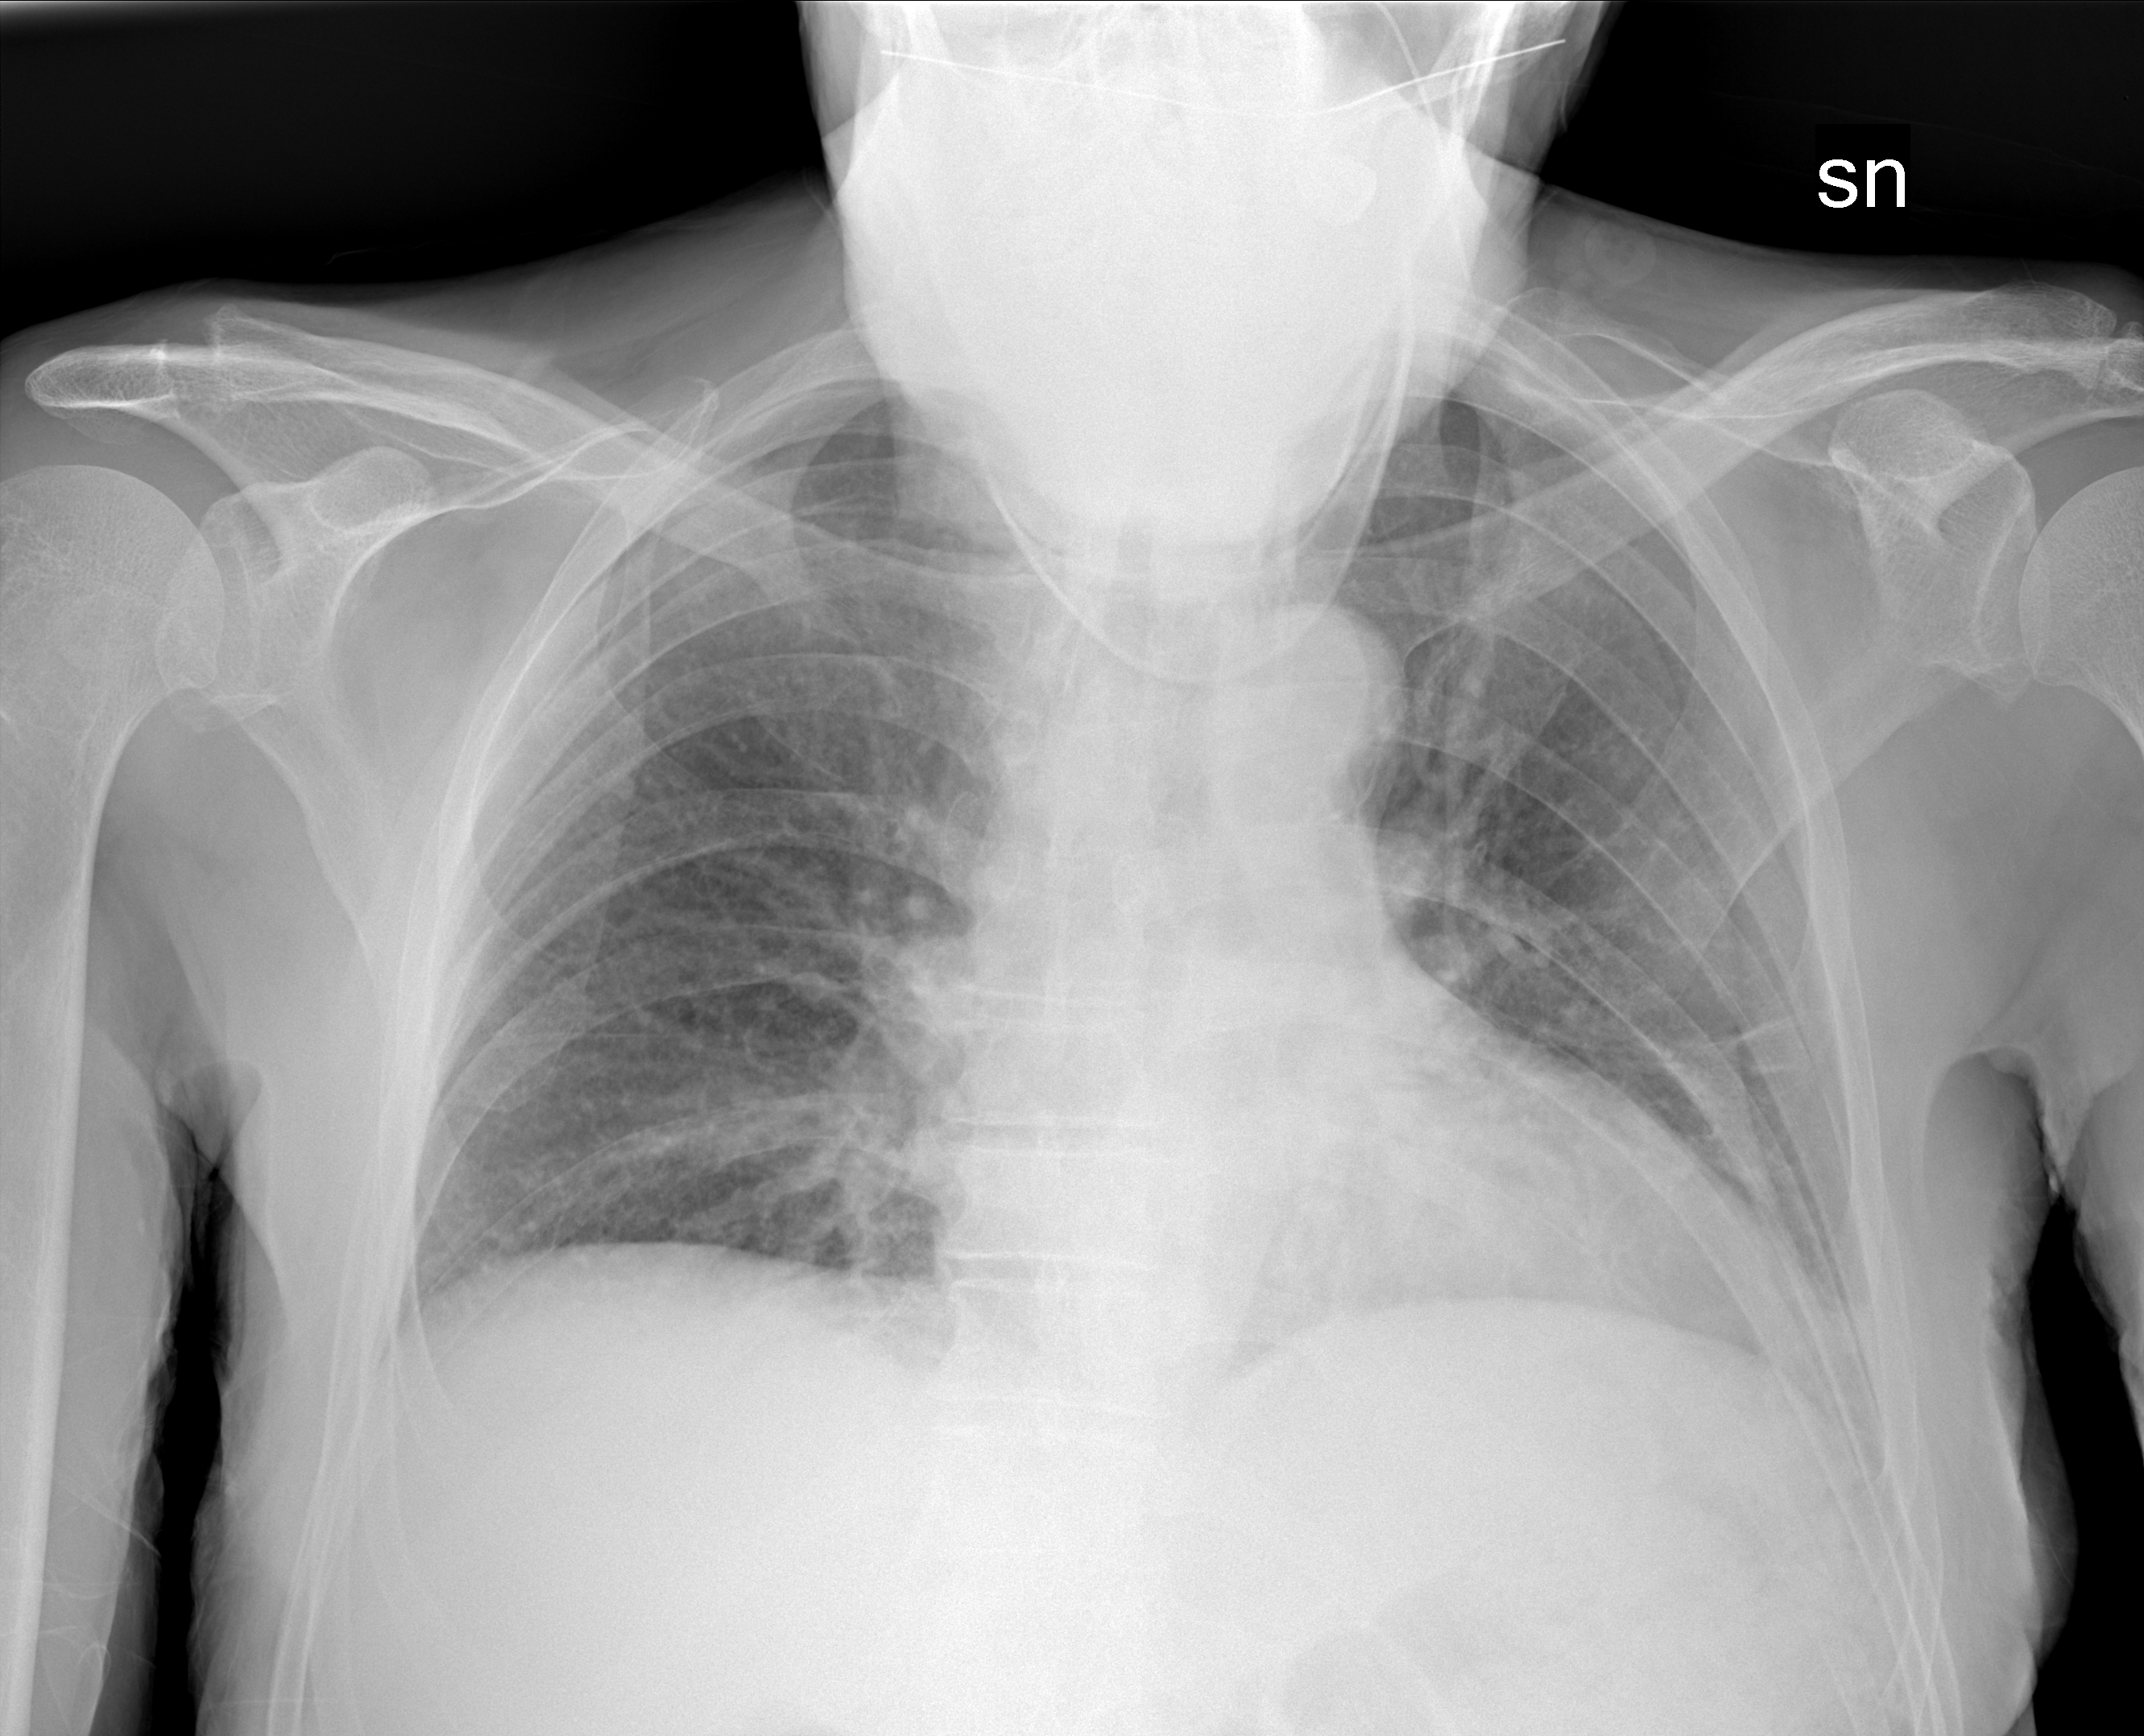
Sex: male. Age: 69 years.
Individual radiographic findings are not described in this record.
Plain film of the chest, AP (anteroposterior) view.
The nasopharyngeal swab was positive for SARS-CoV-2.
Review by radiologists found no apparent lung pathology.